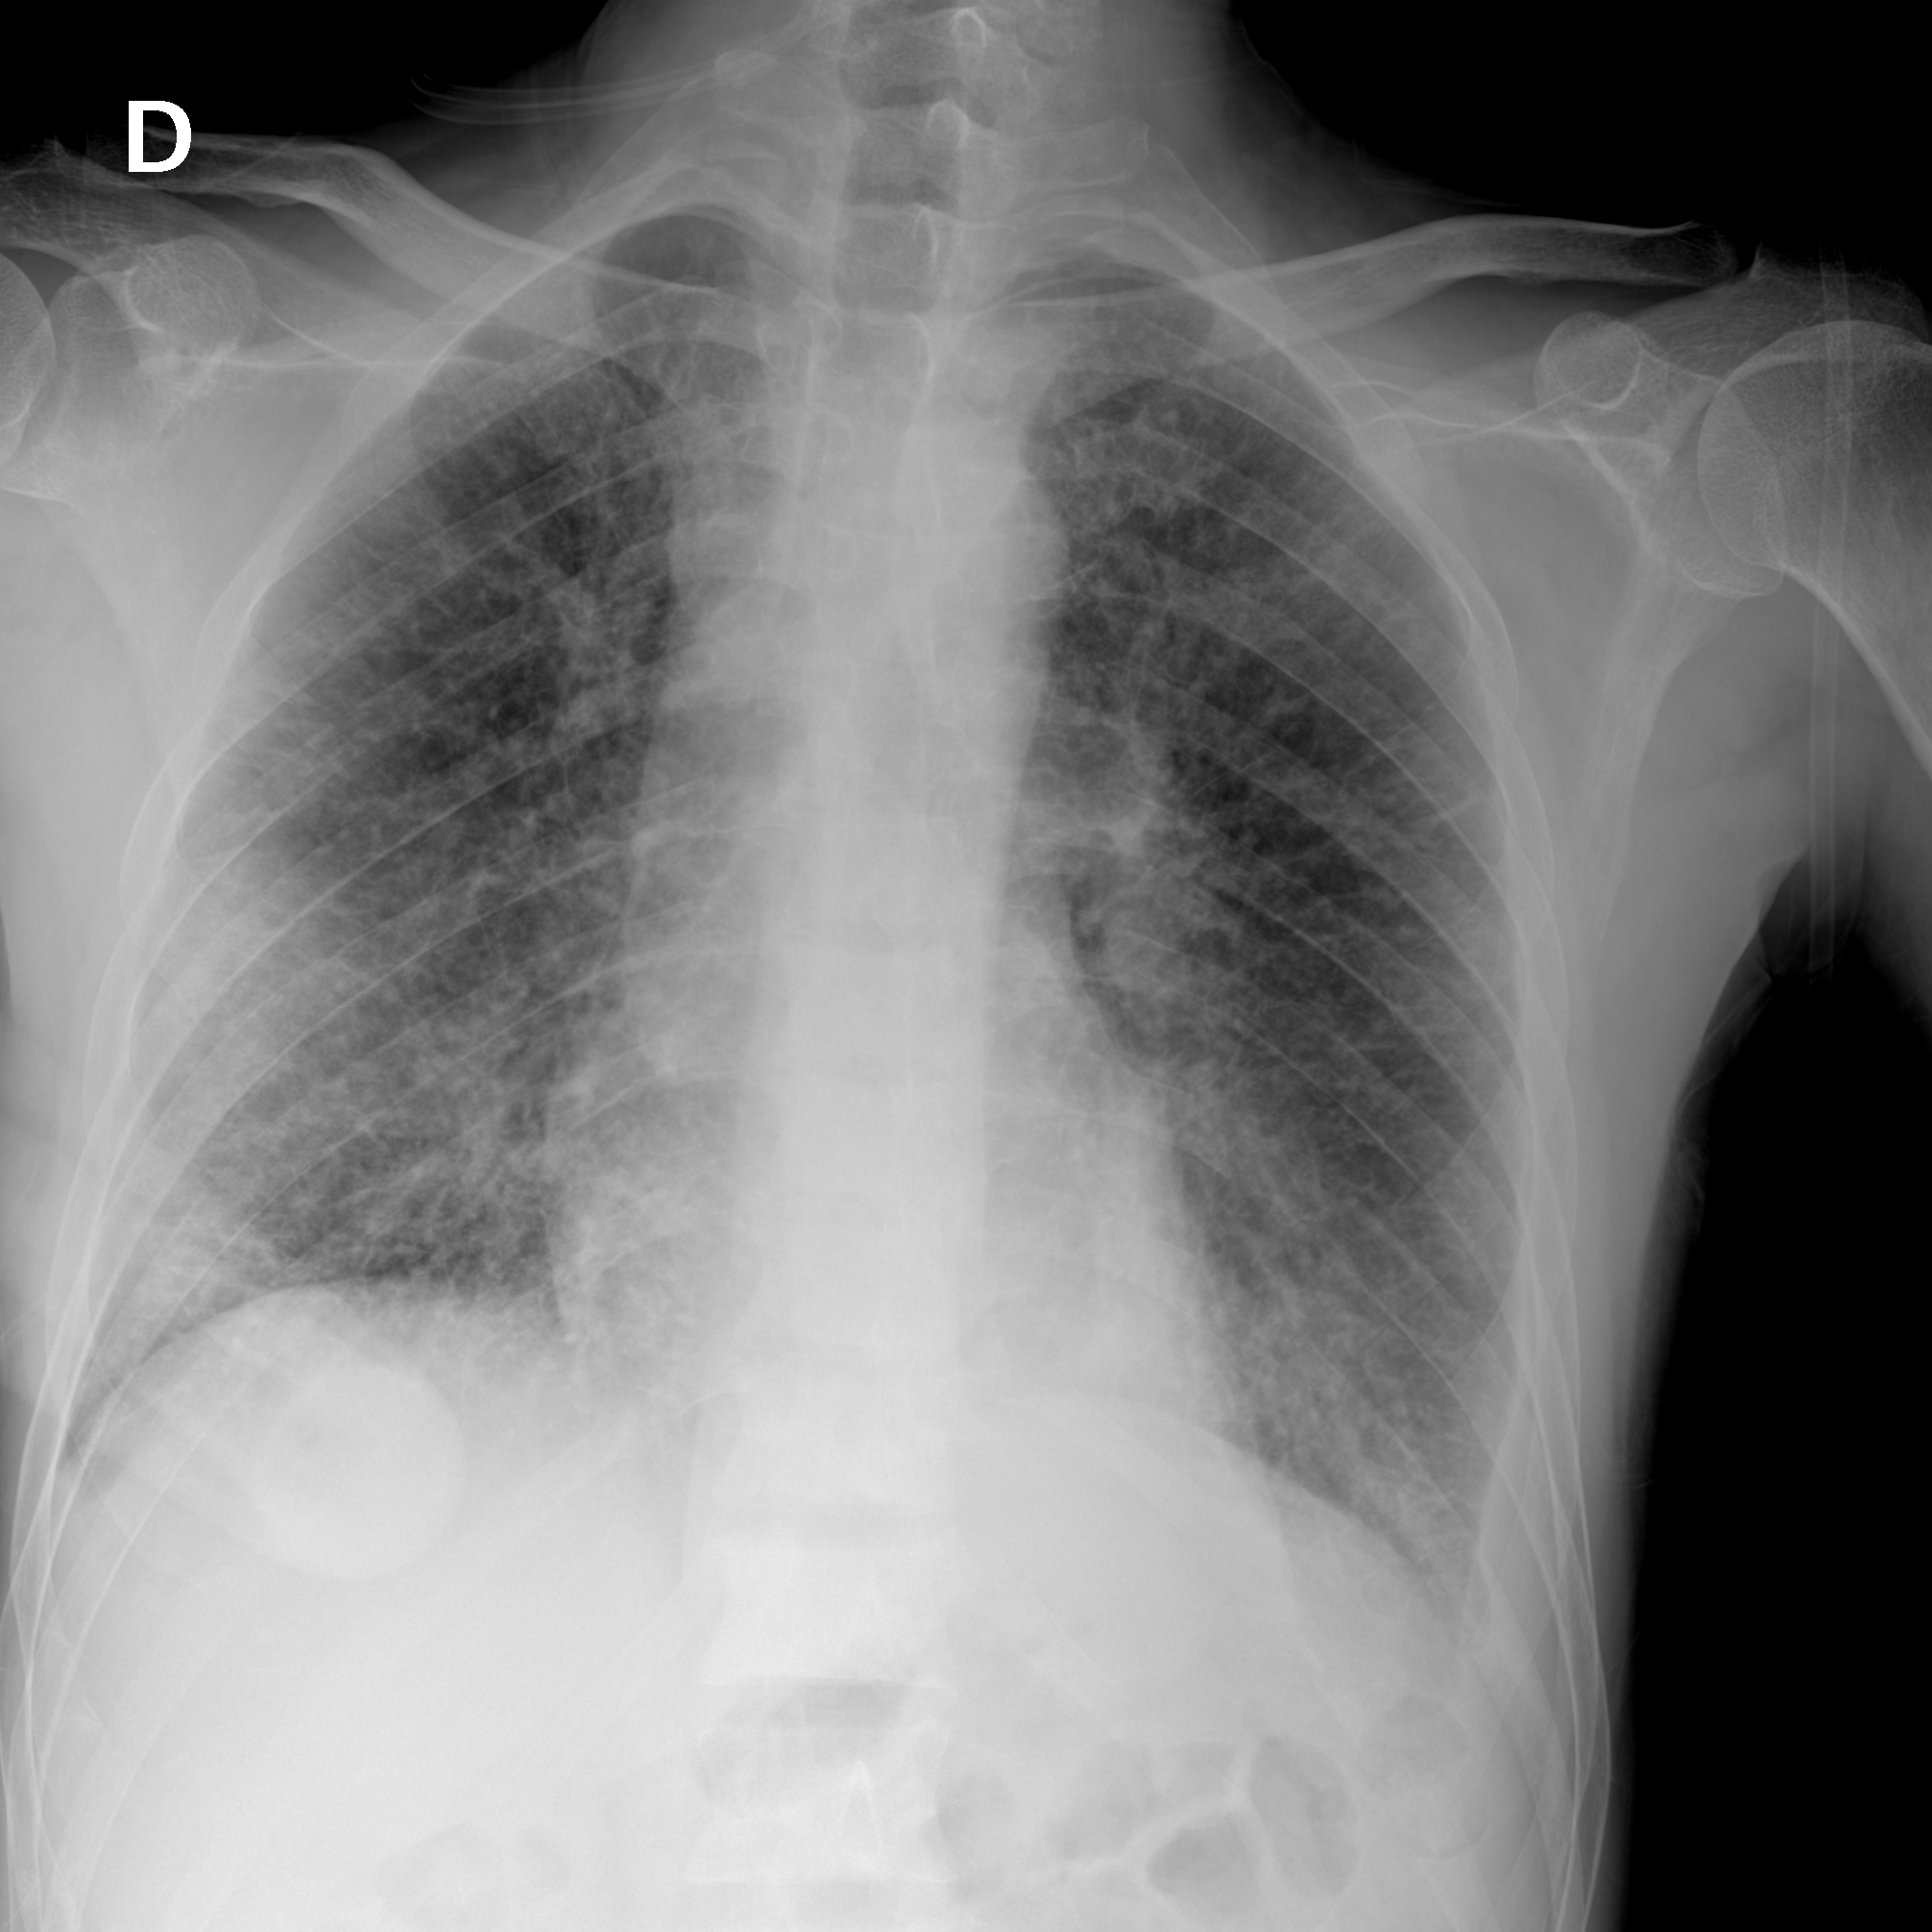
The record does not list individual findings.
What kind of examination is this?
Radiograph of the thorax, anteroposterior (AP) projection.
Laboratory testing of a nasopharyngeal swab was positive for SARS-CoV-2.